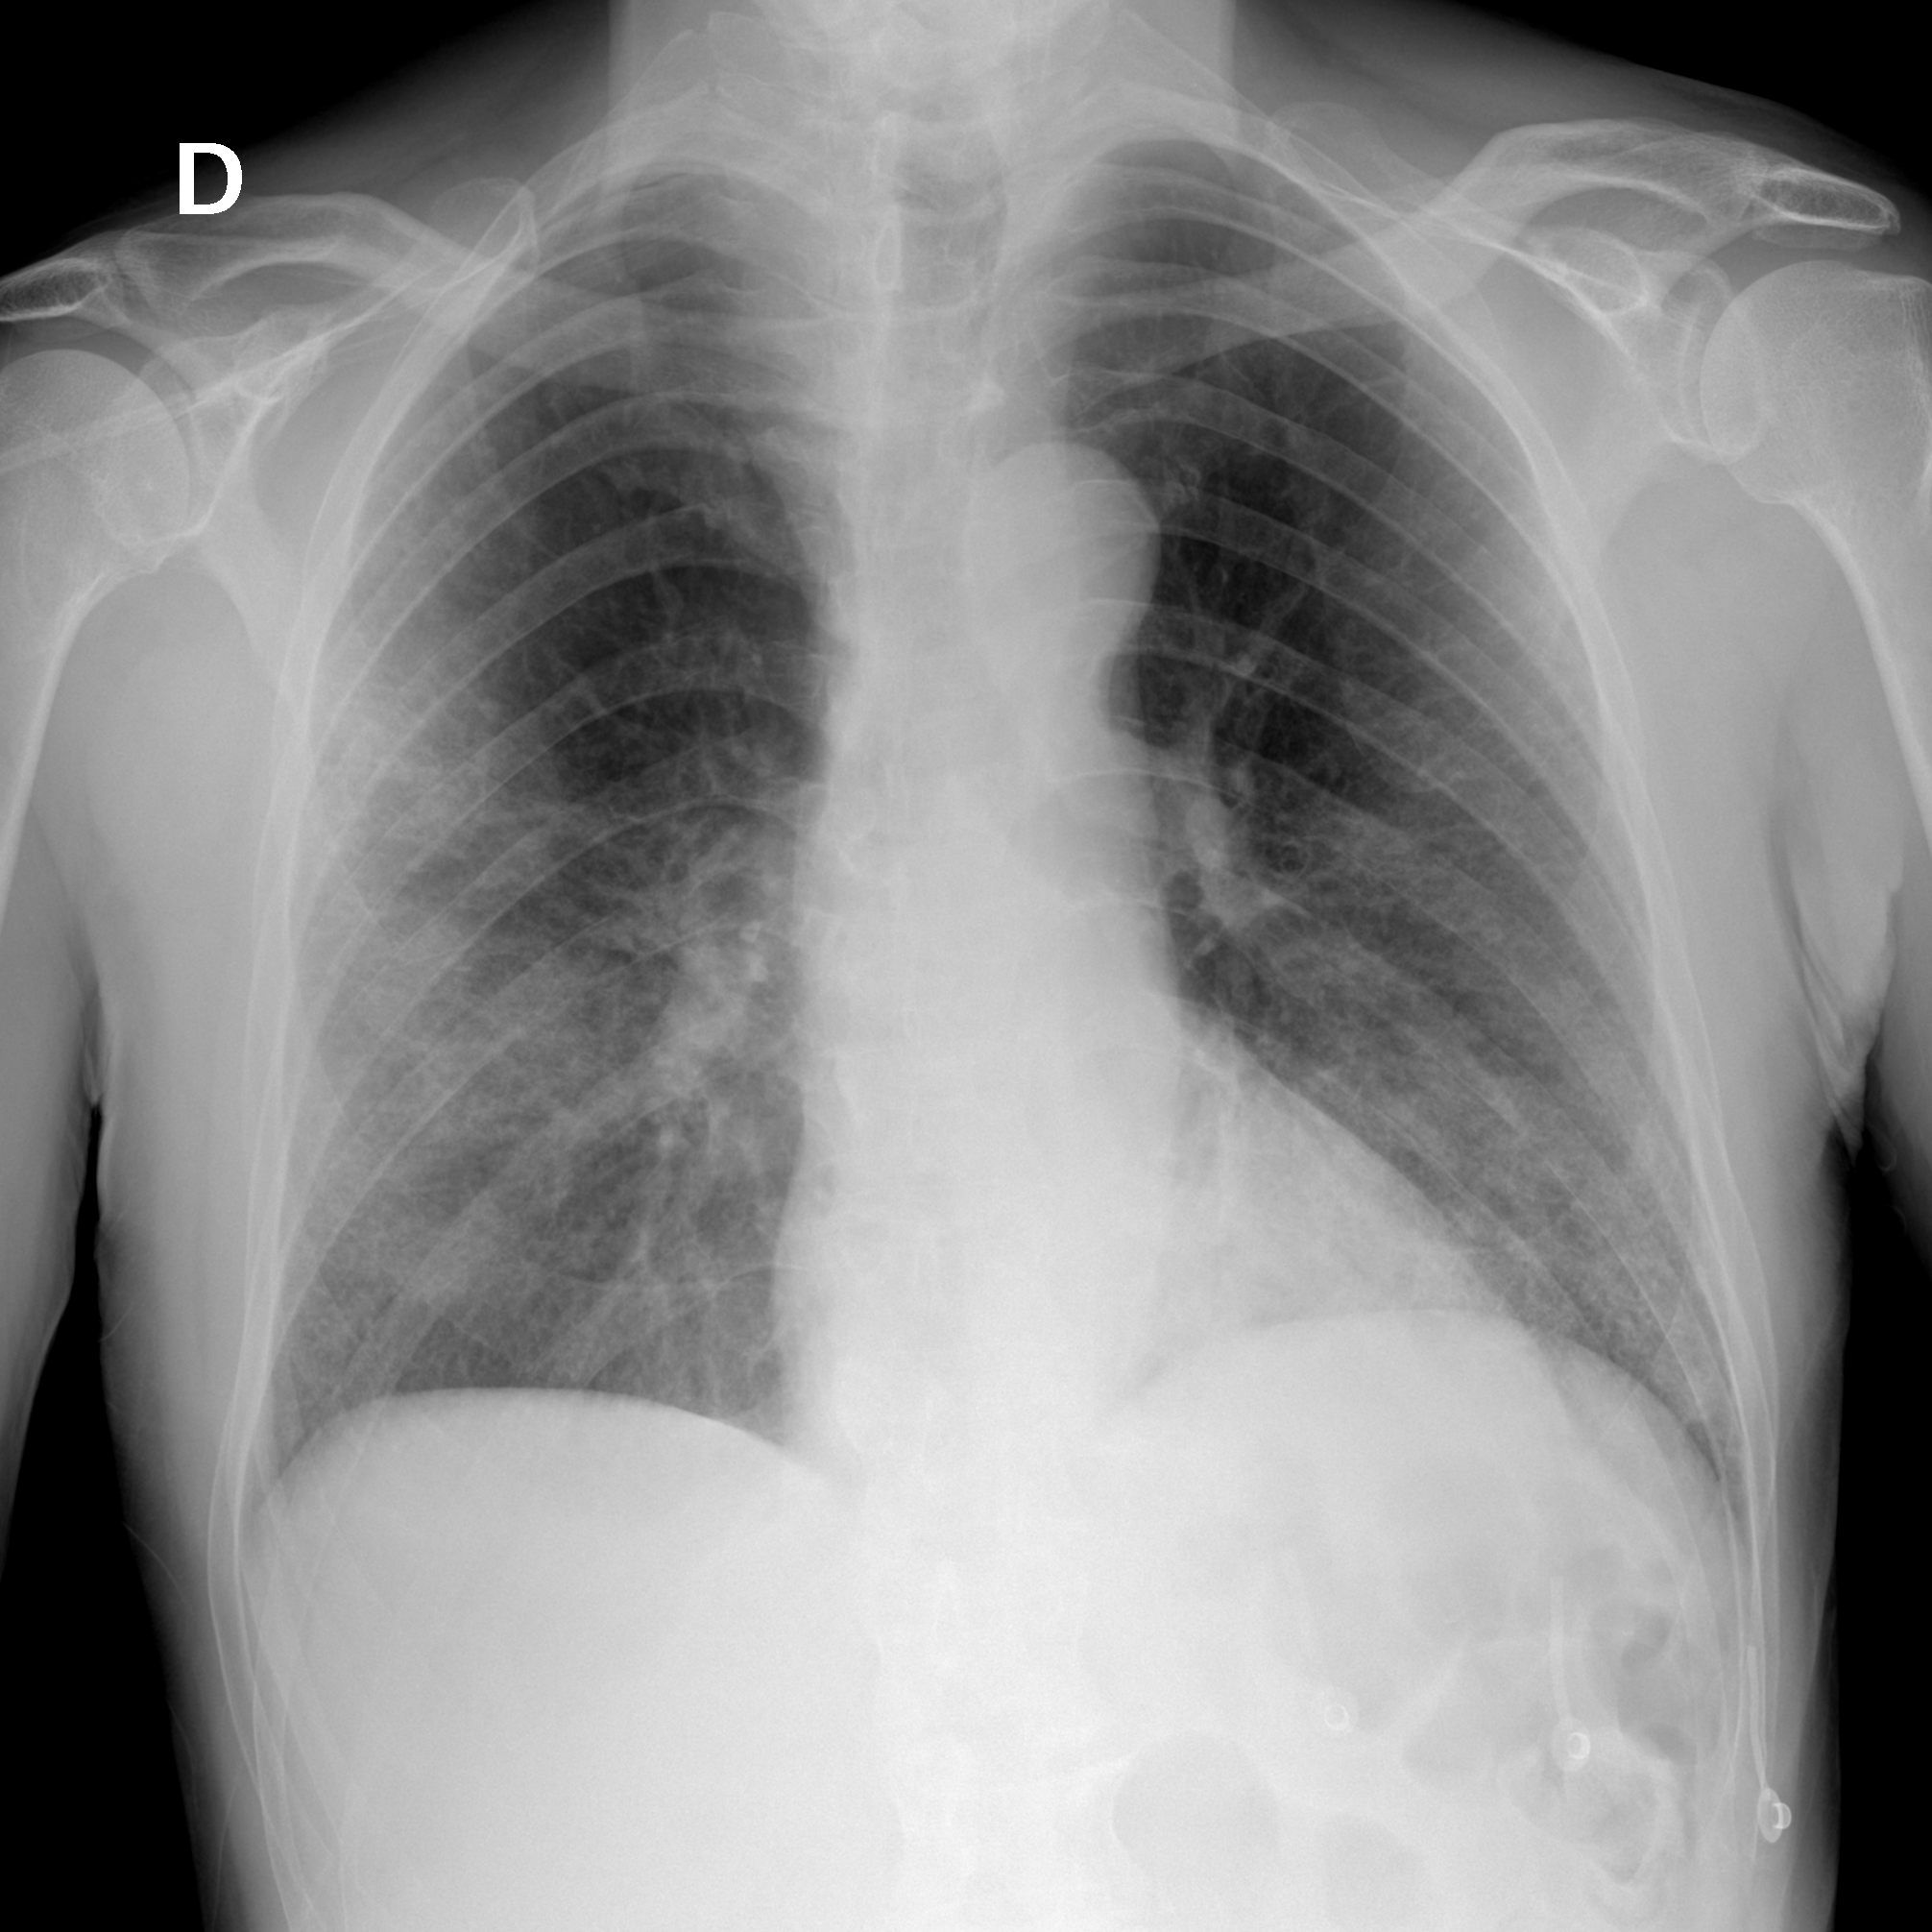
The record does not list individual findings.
CXR, AP.
LABORATORY (SARS-CoV-2, nasopharyngeal swab):
Positive (virus detected).